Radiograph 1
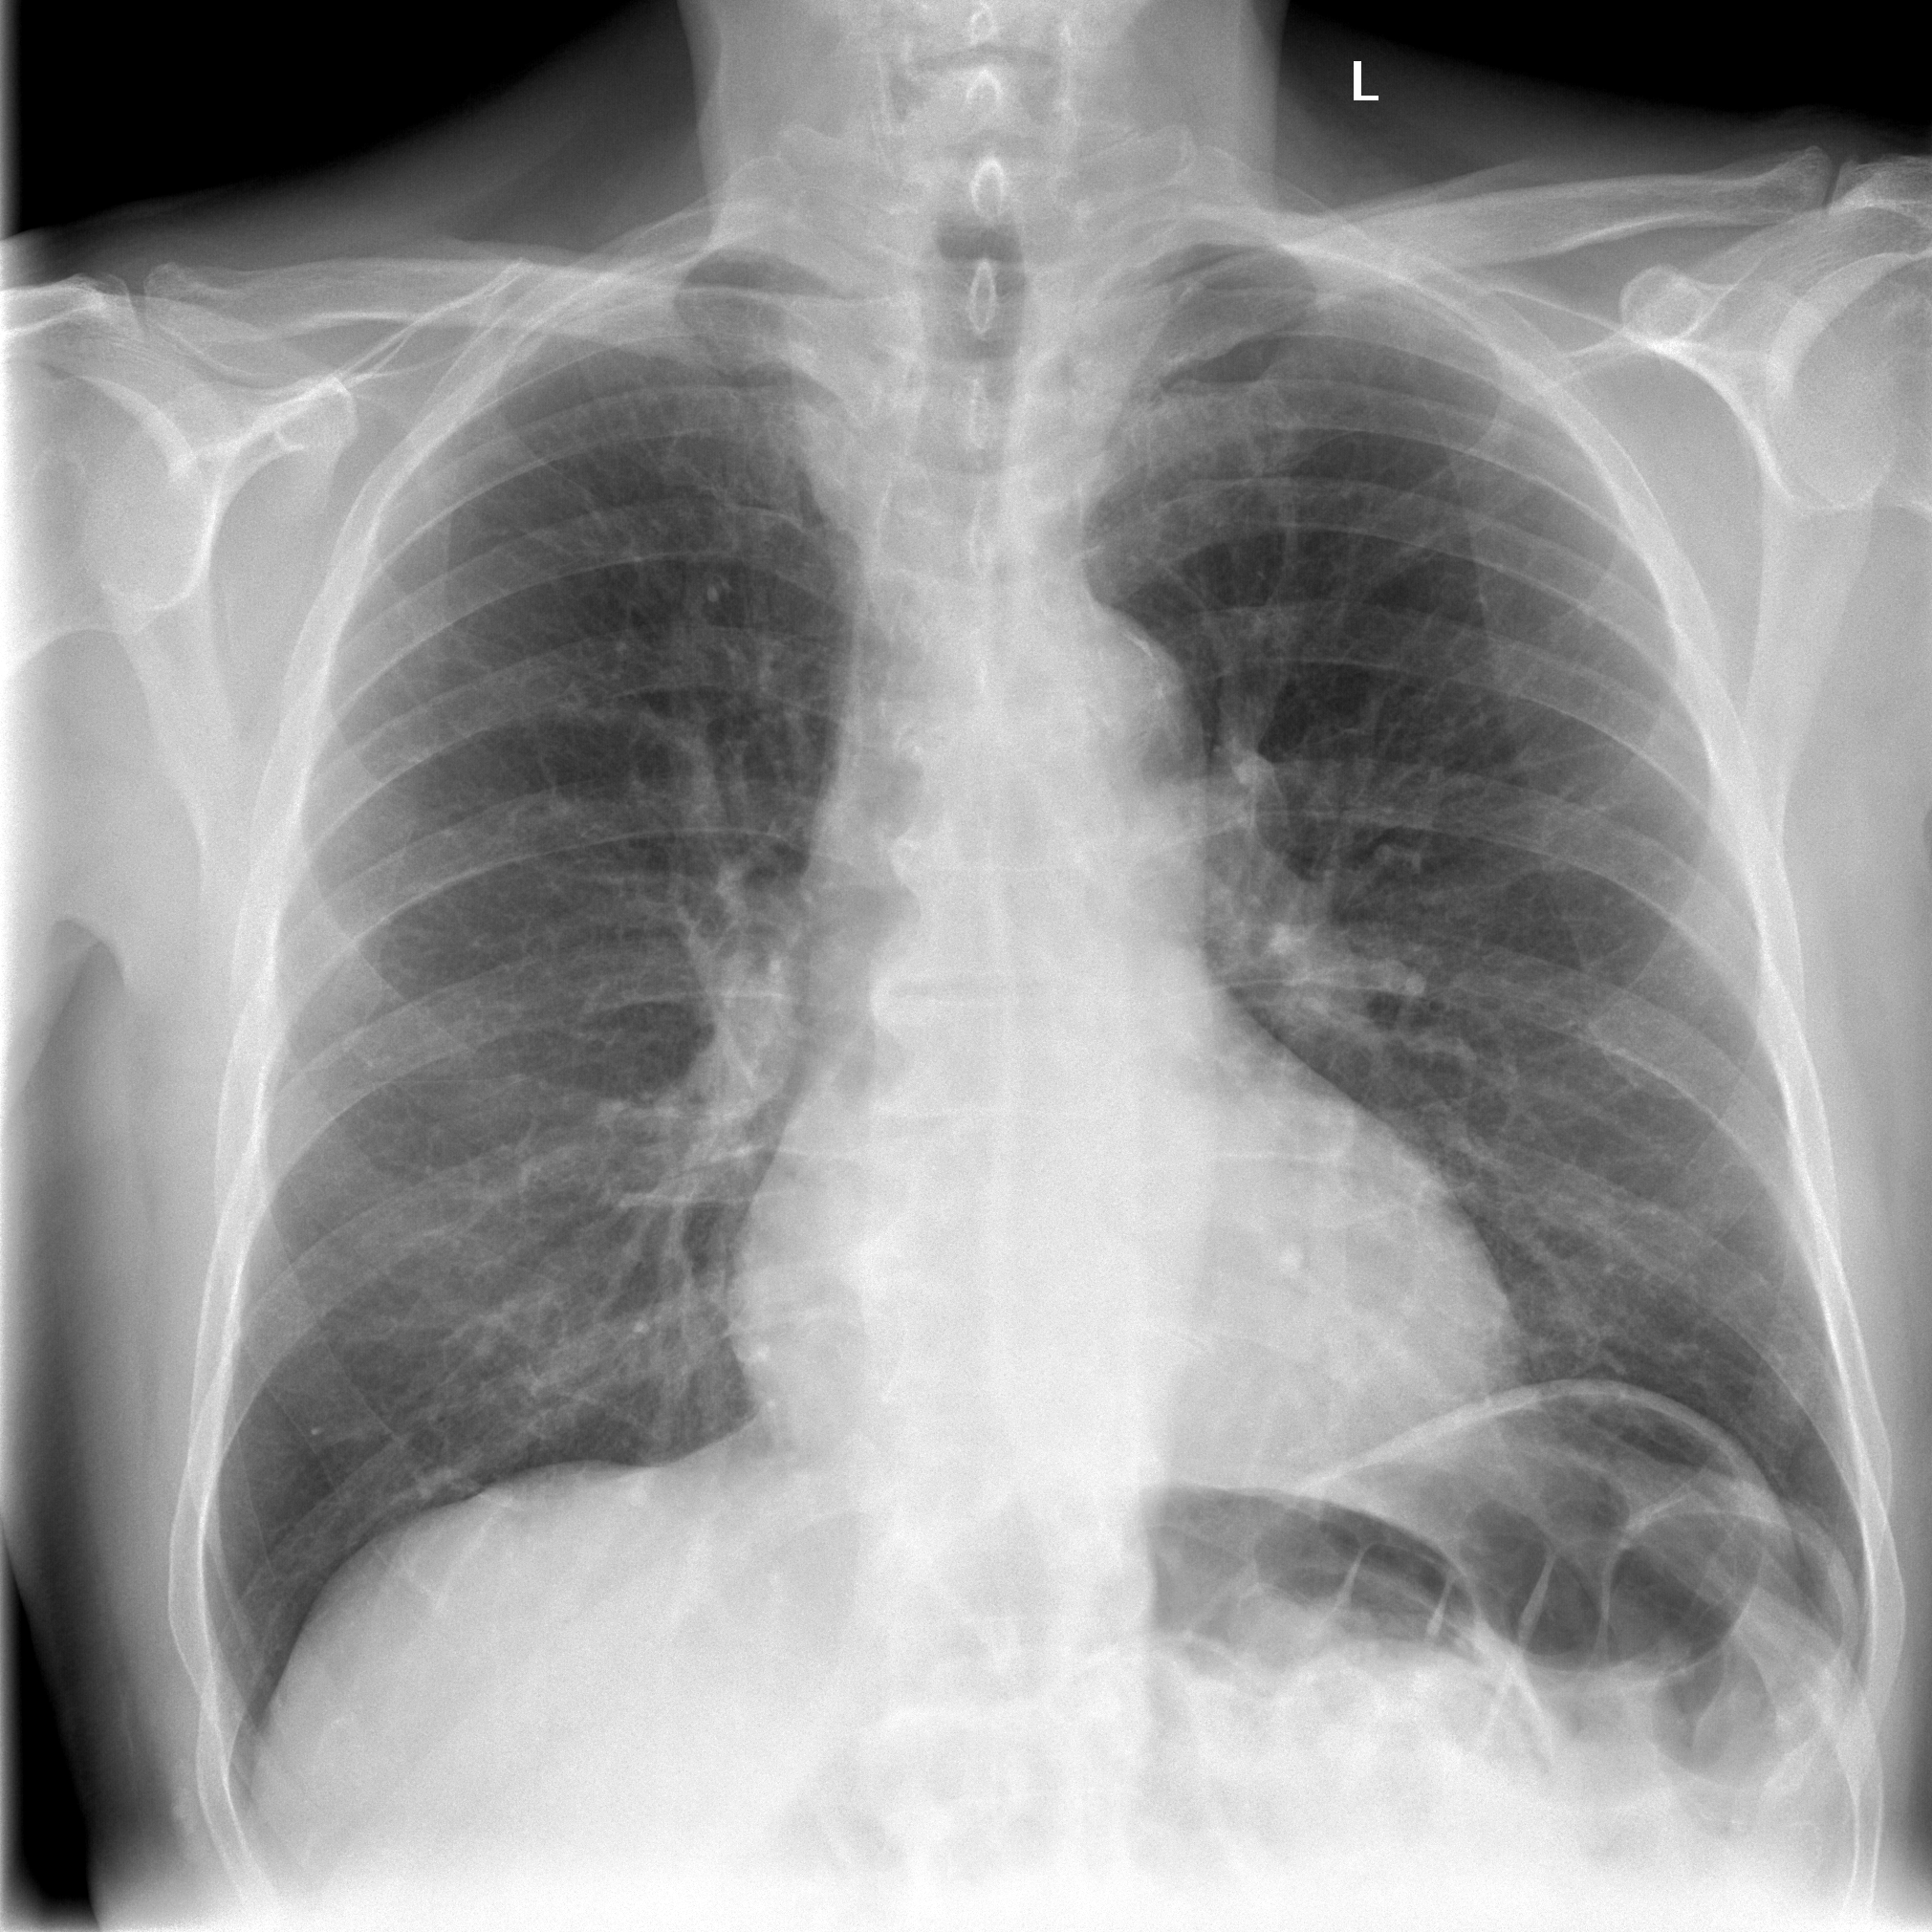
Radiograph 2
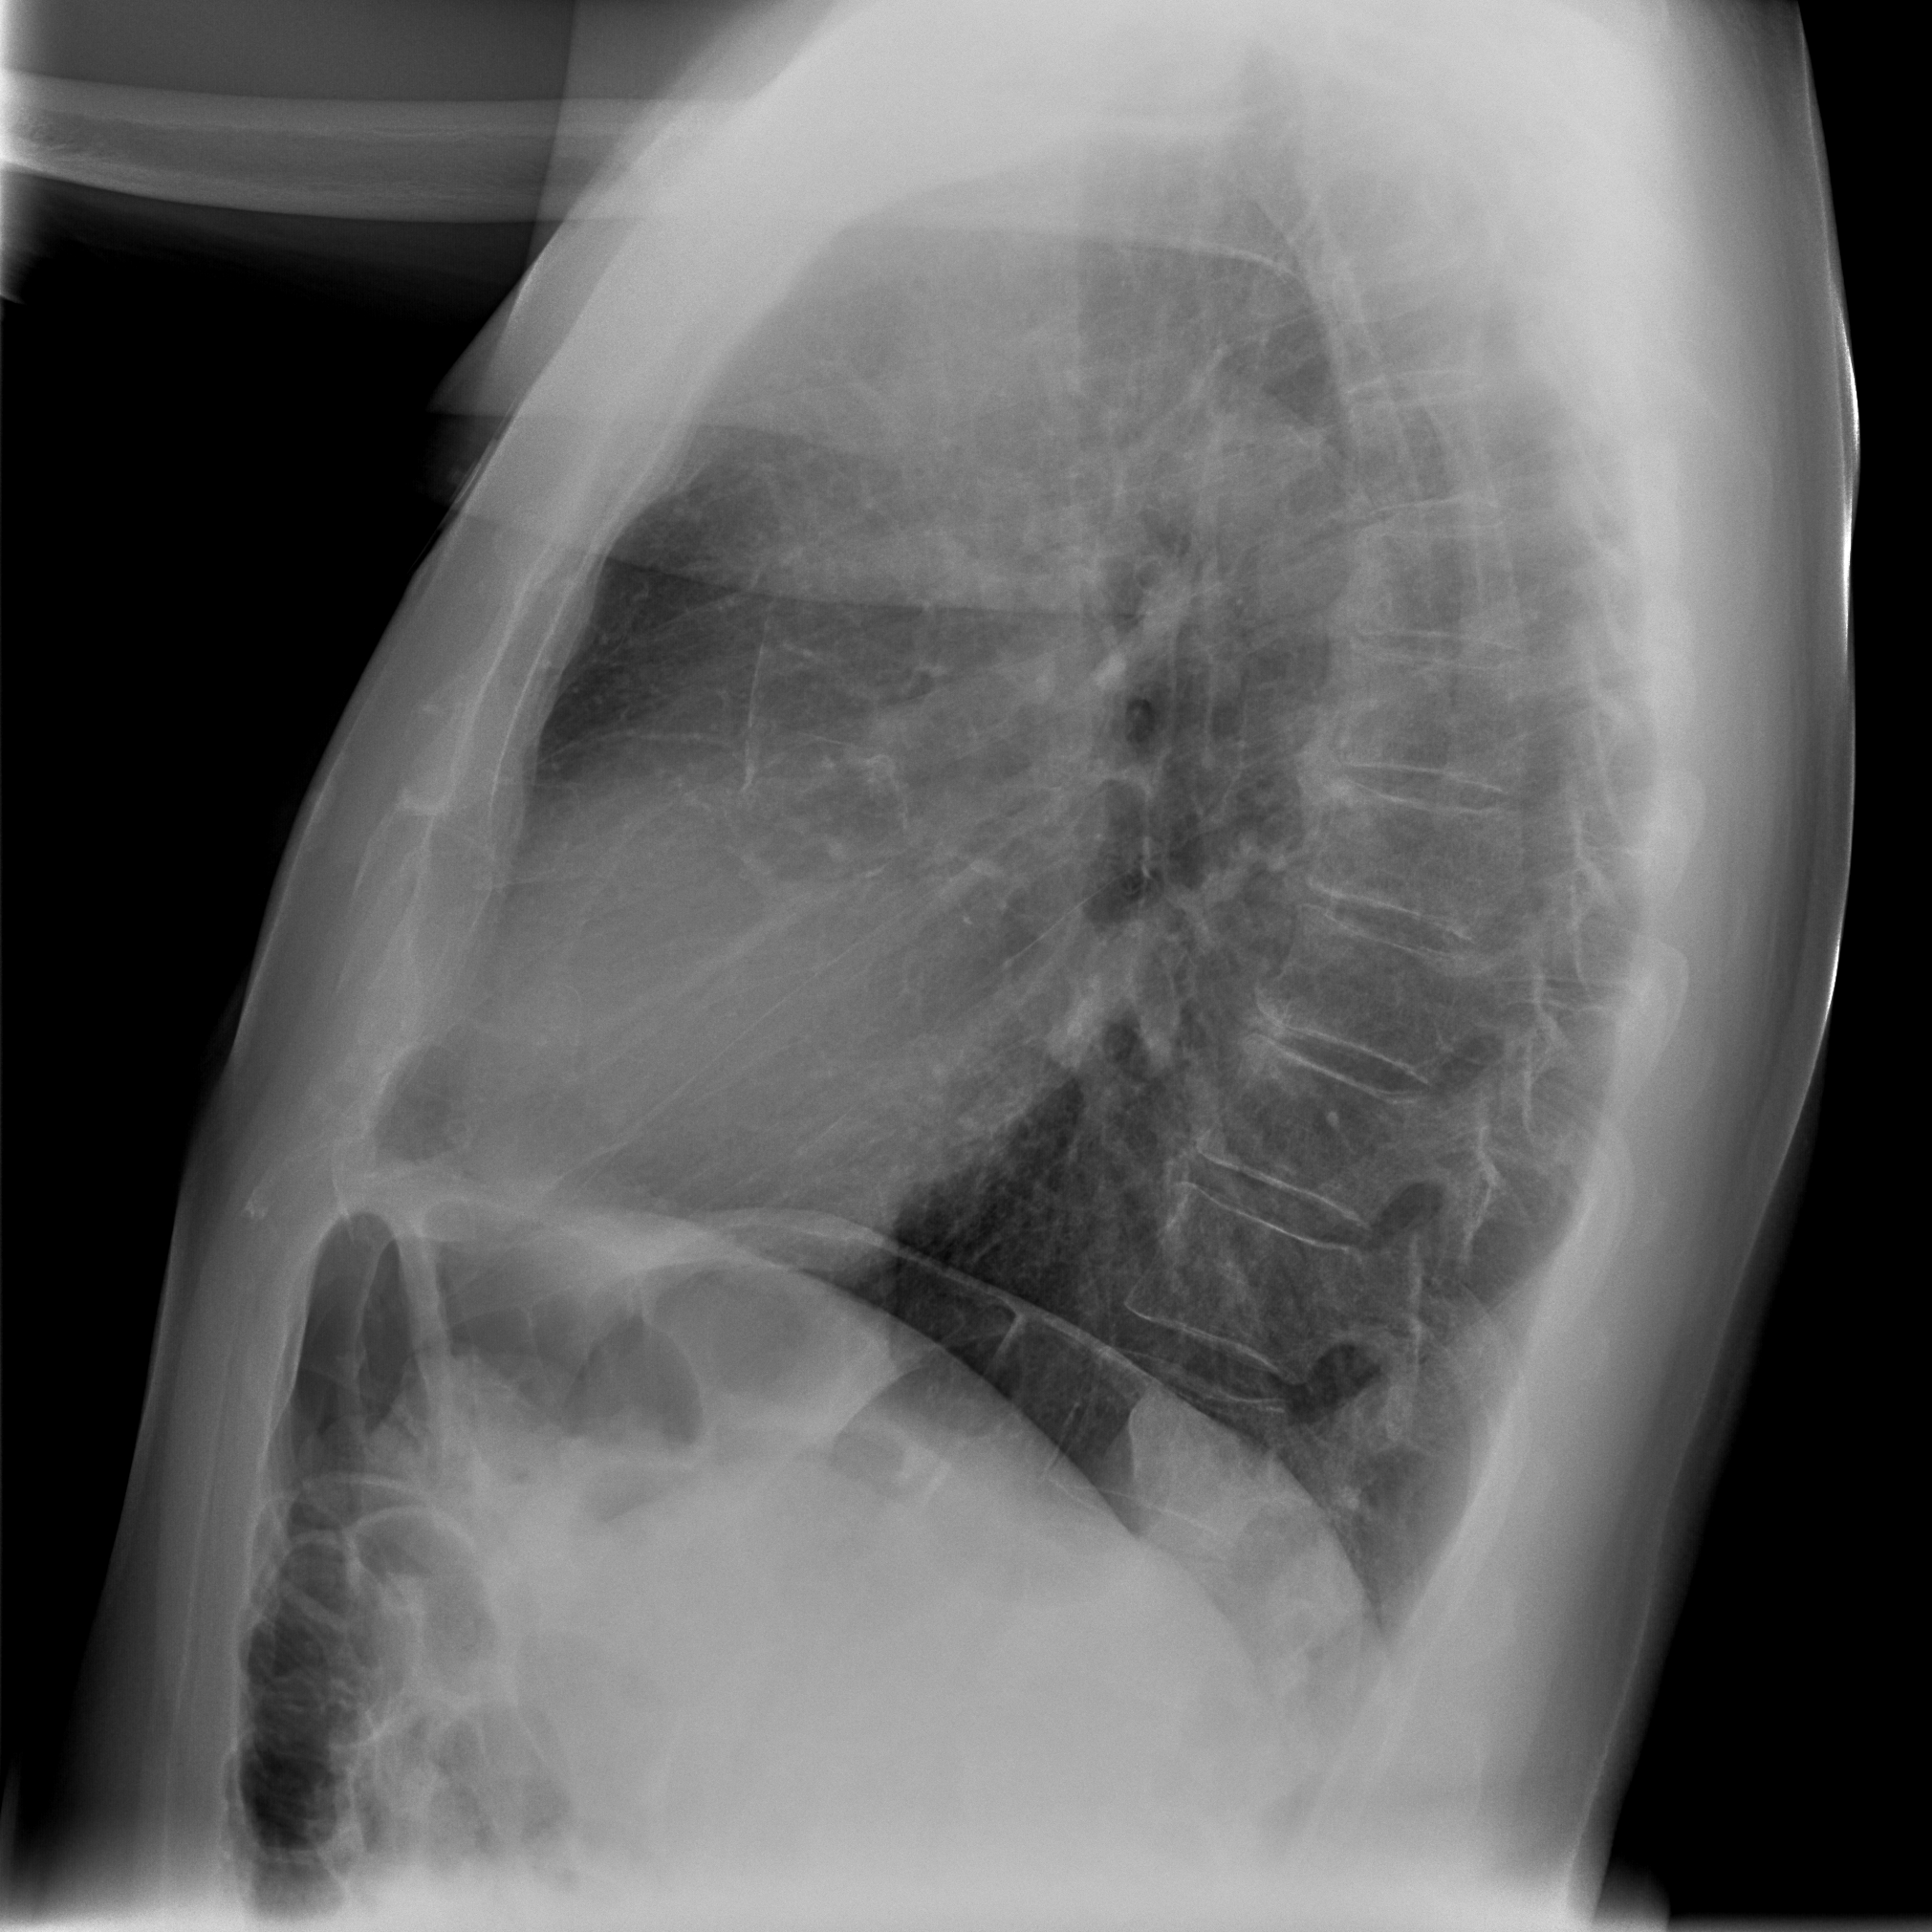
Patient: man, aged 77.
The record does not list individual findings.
Two chest films of the same patient: PA (Radiograph 1), lateral (Radiograph 2).
The nasopharyngeal swab was positive for SARS-CoV-2.
The examination was classed as showing no apparent lung pathology.